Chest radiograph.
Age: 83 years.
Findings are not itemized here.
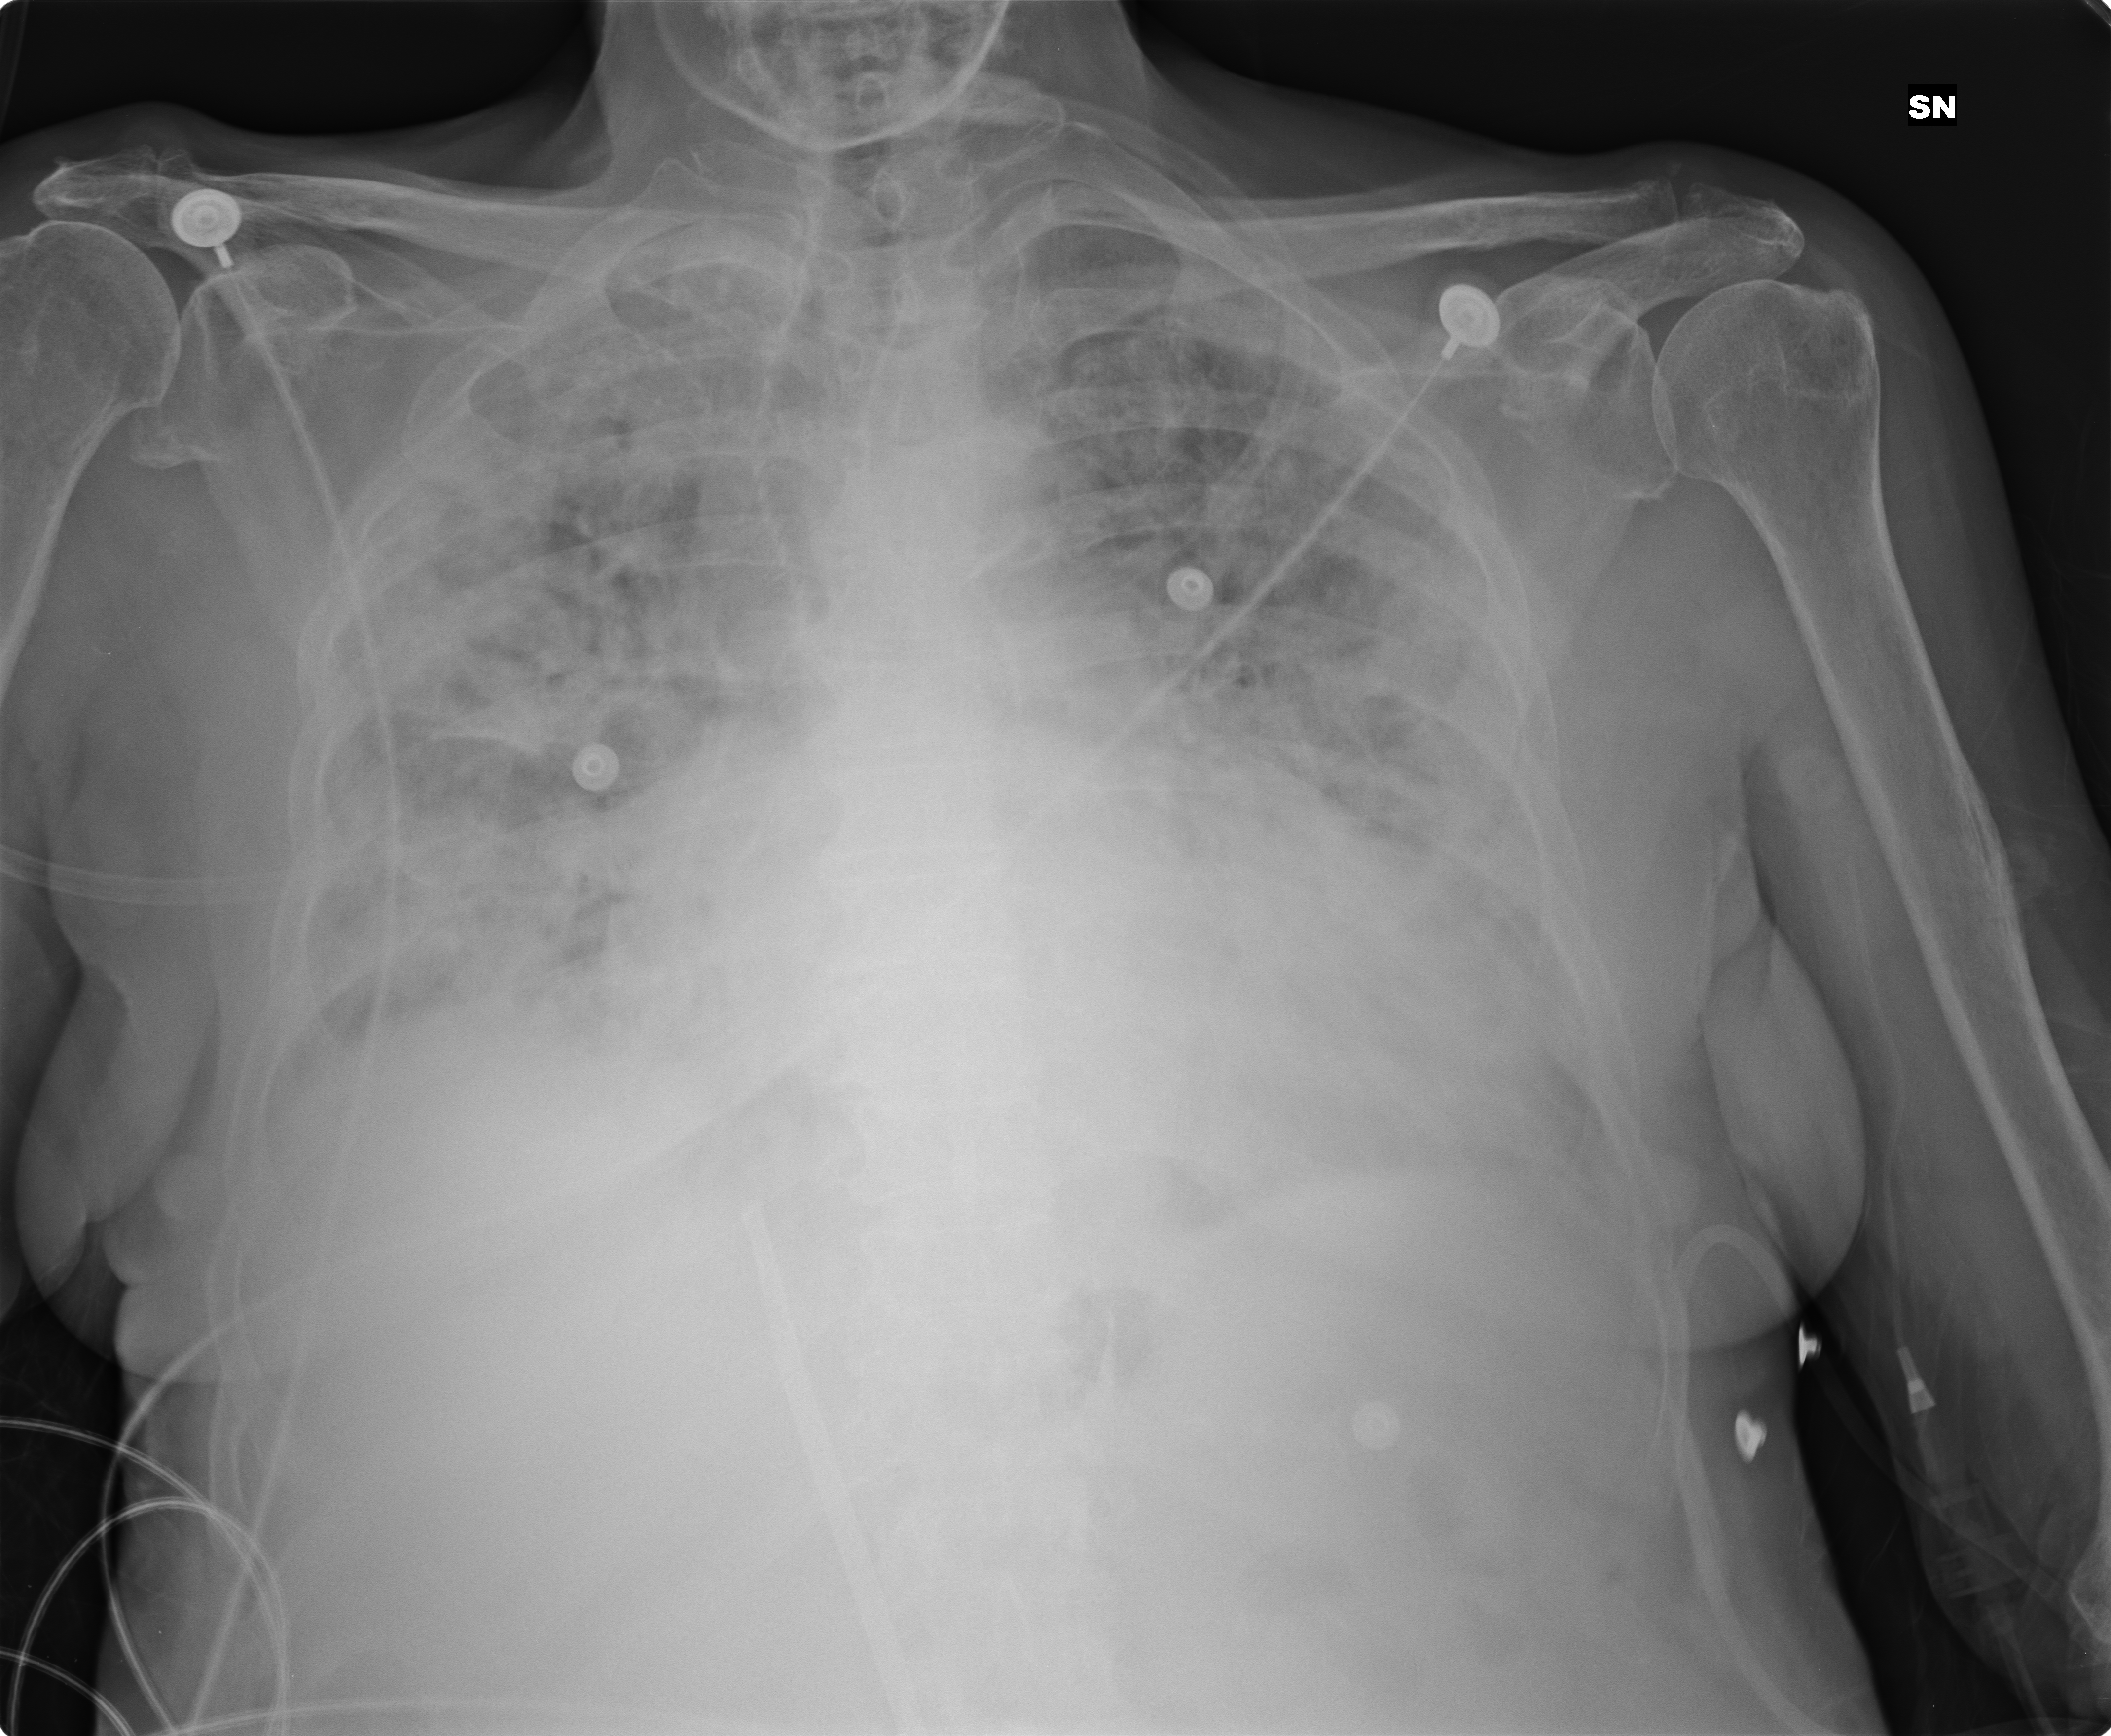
Patient sex: female
SARS-CoV-2 swab result: positive (virus detected)
Radiologists' label: abnormal (finding recorded)